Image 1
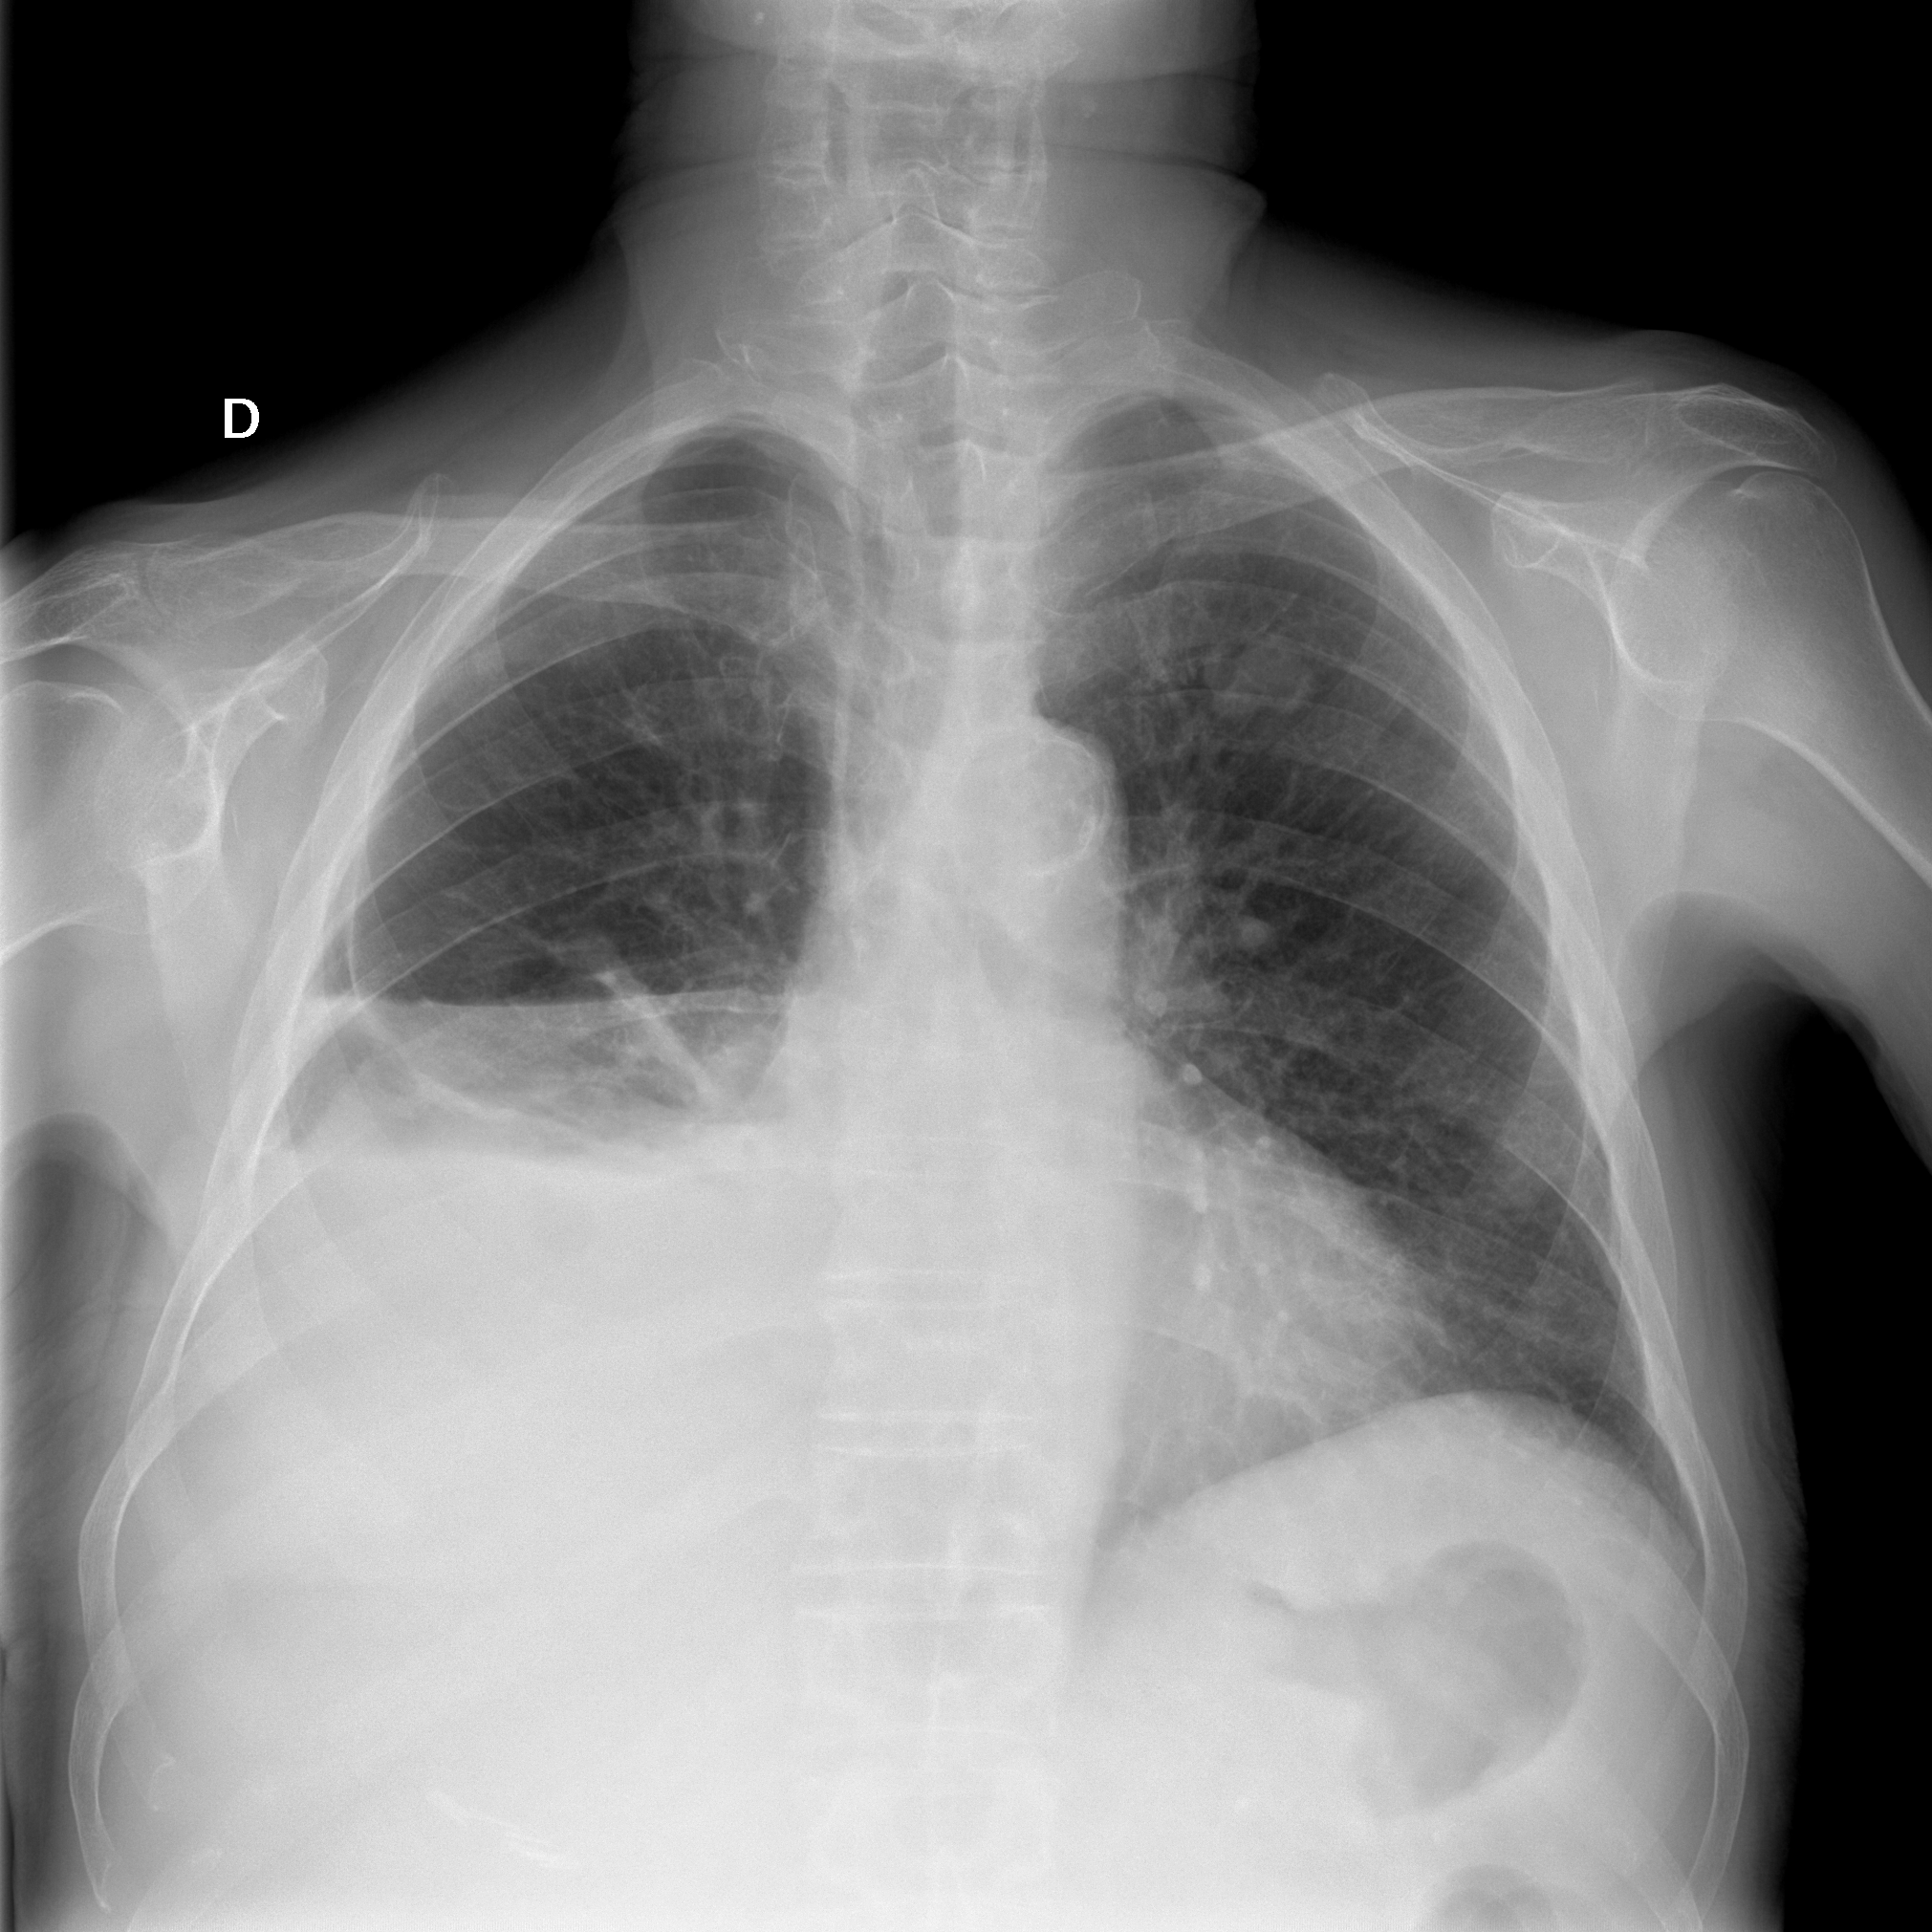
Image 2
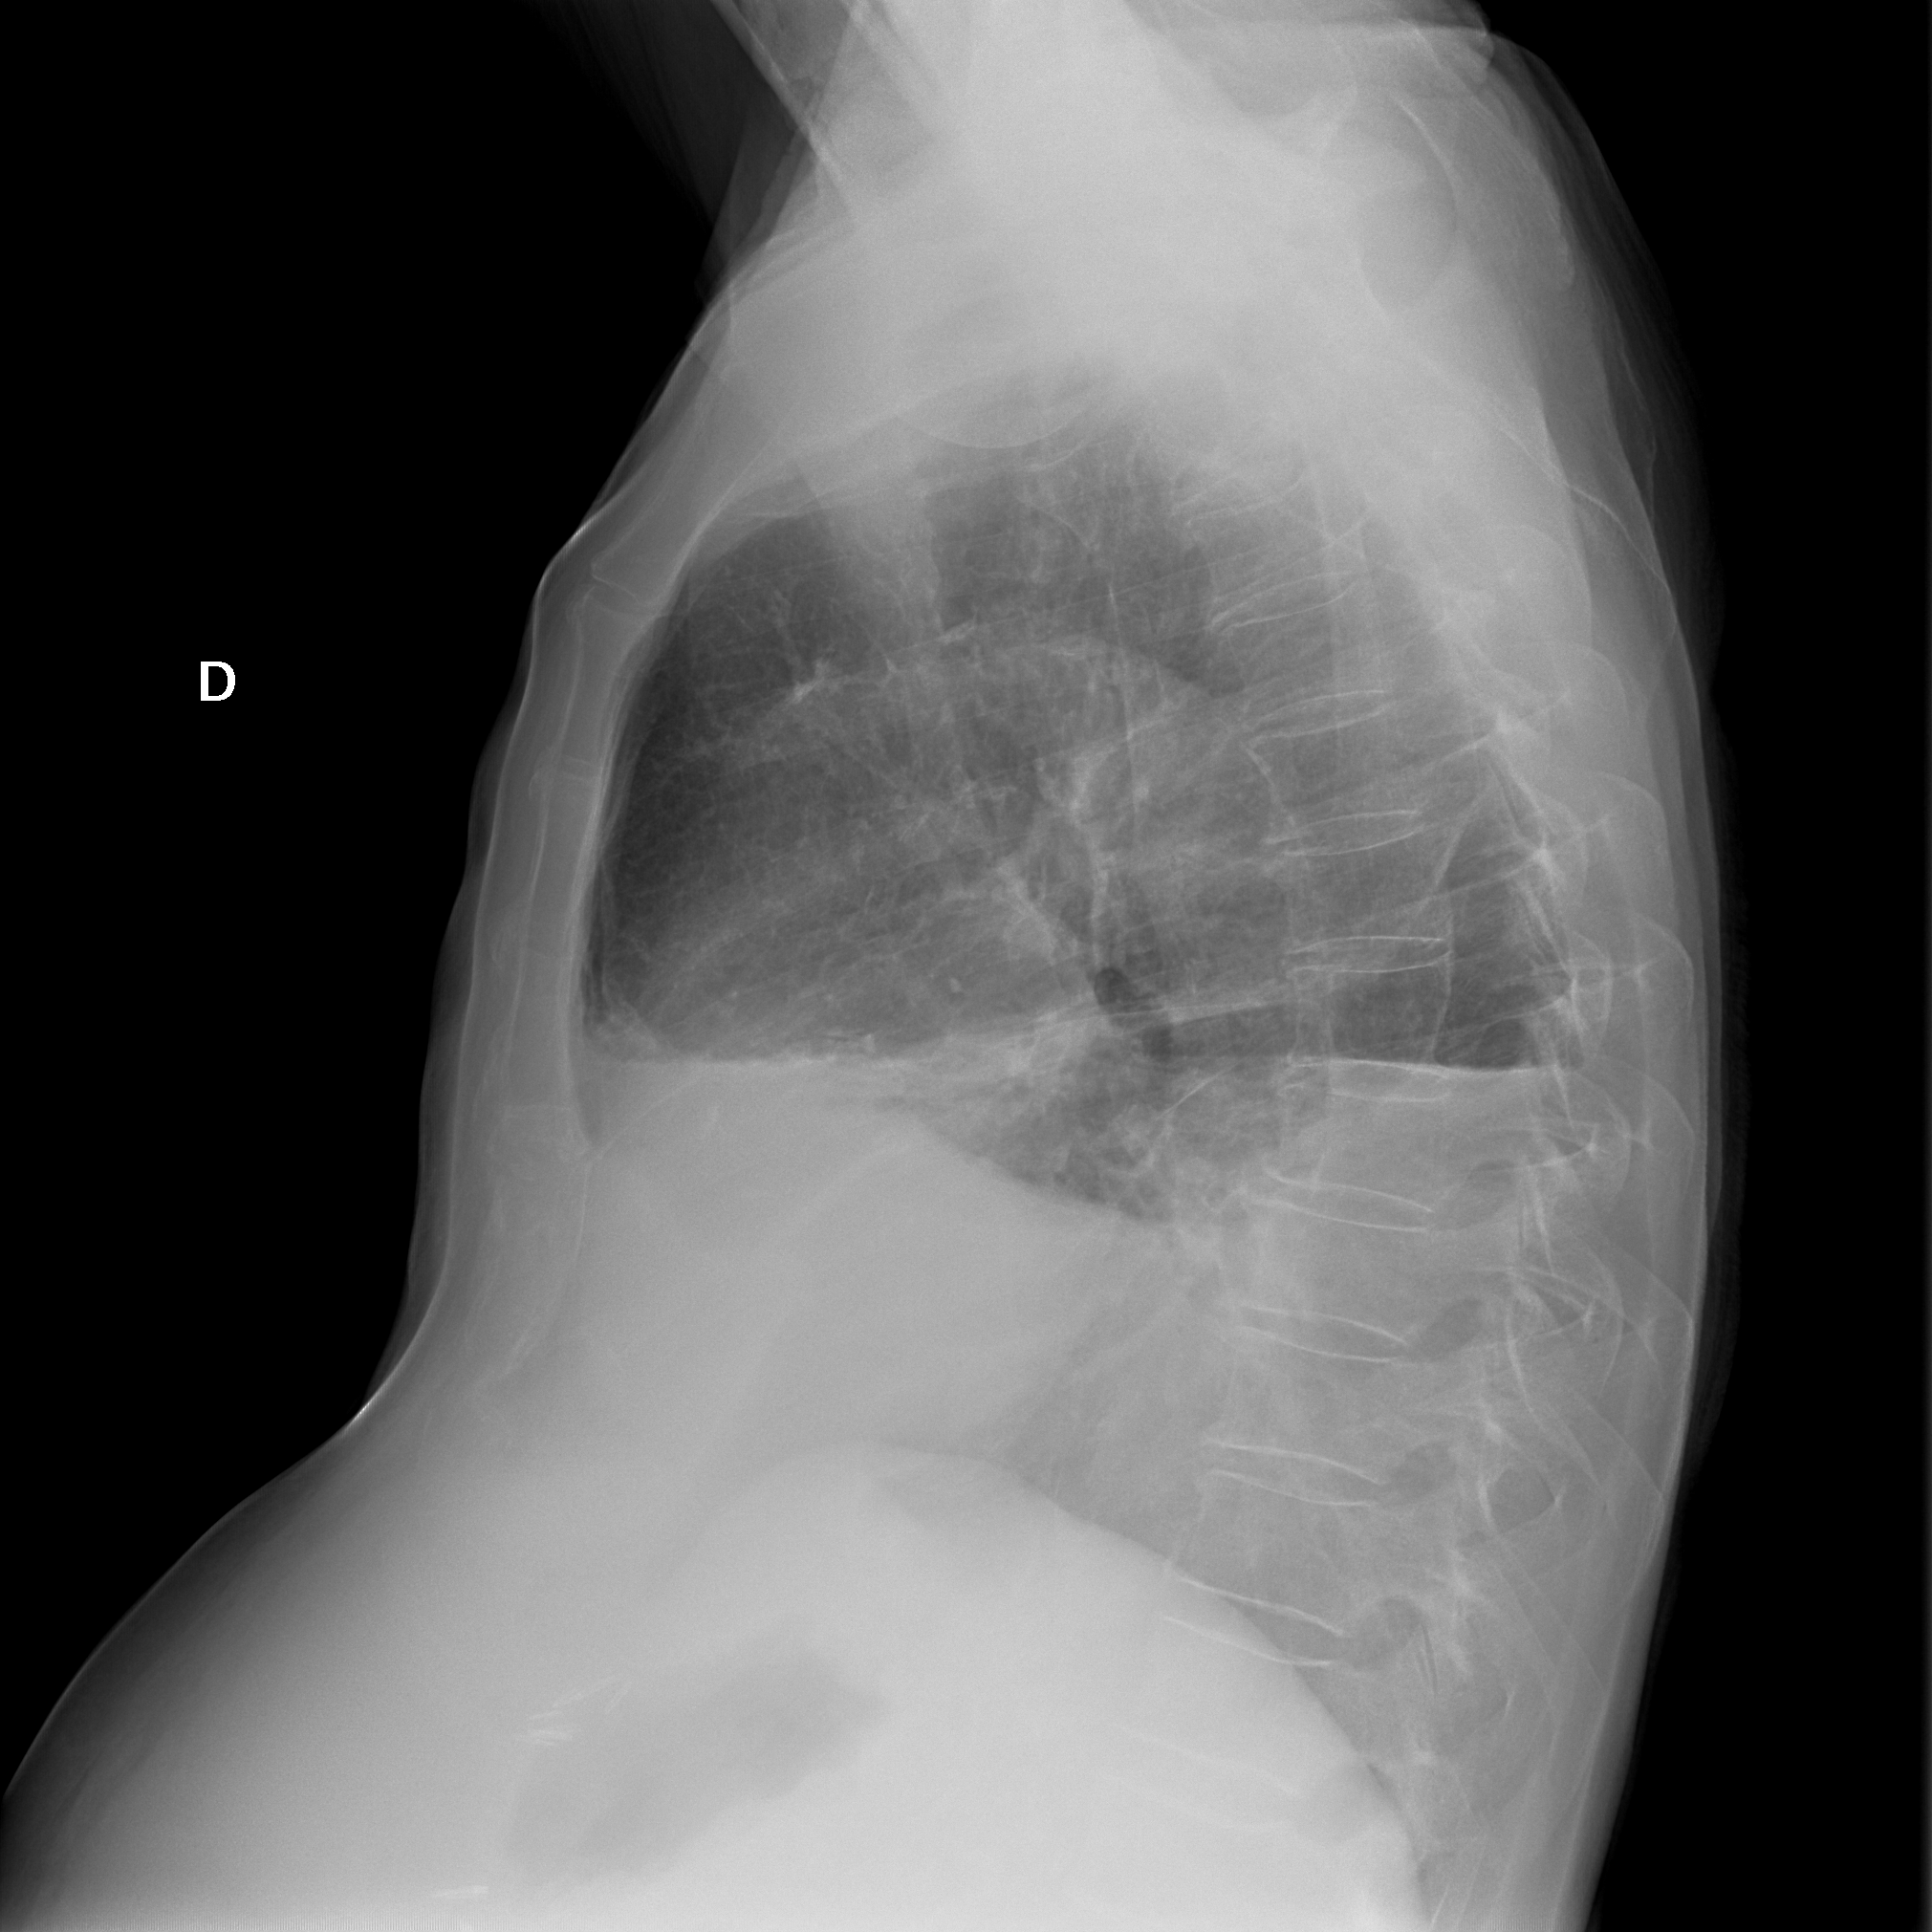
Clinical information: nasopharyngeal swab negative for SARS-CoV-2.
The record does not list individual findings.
Two chest films of the same patient: PA (Image 1), lateral (Image 2).
The examination was labelled abnormal.